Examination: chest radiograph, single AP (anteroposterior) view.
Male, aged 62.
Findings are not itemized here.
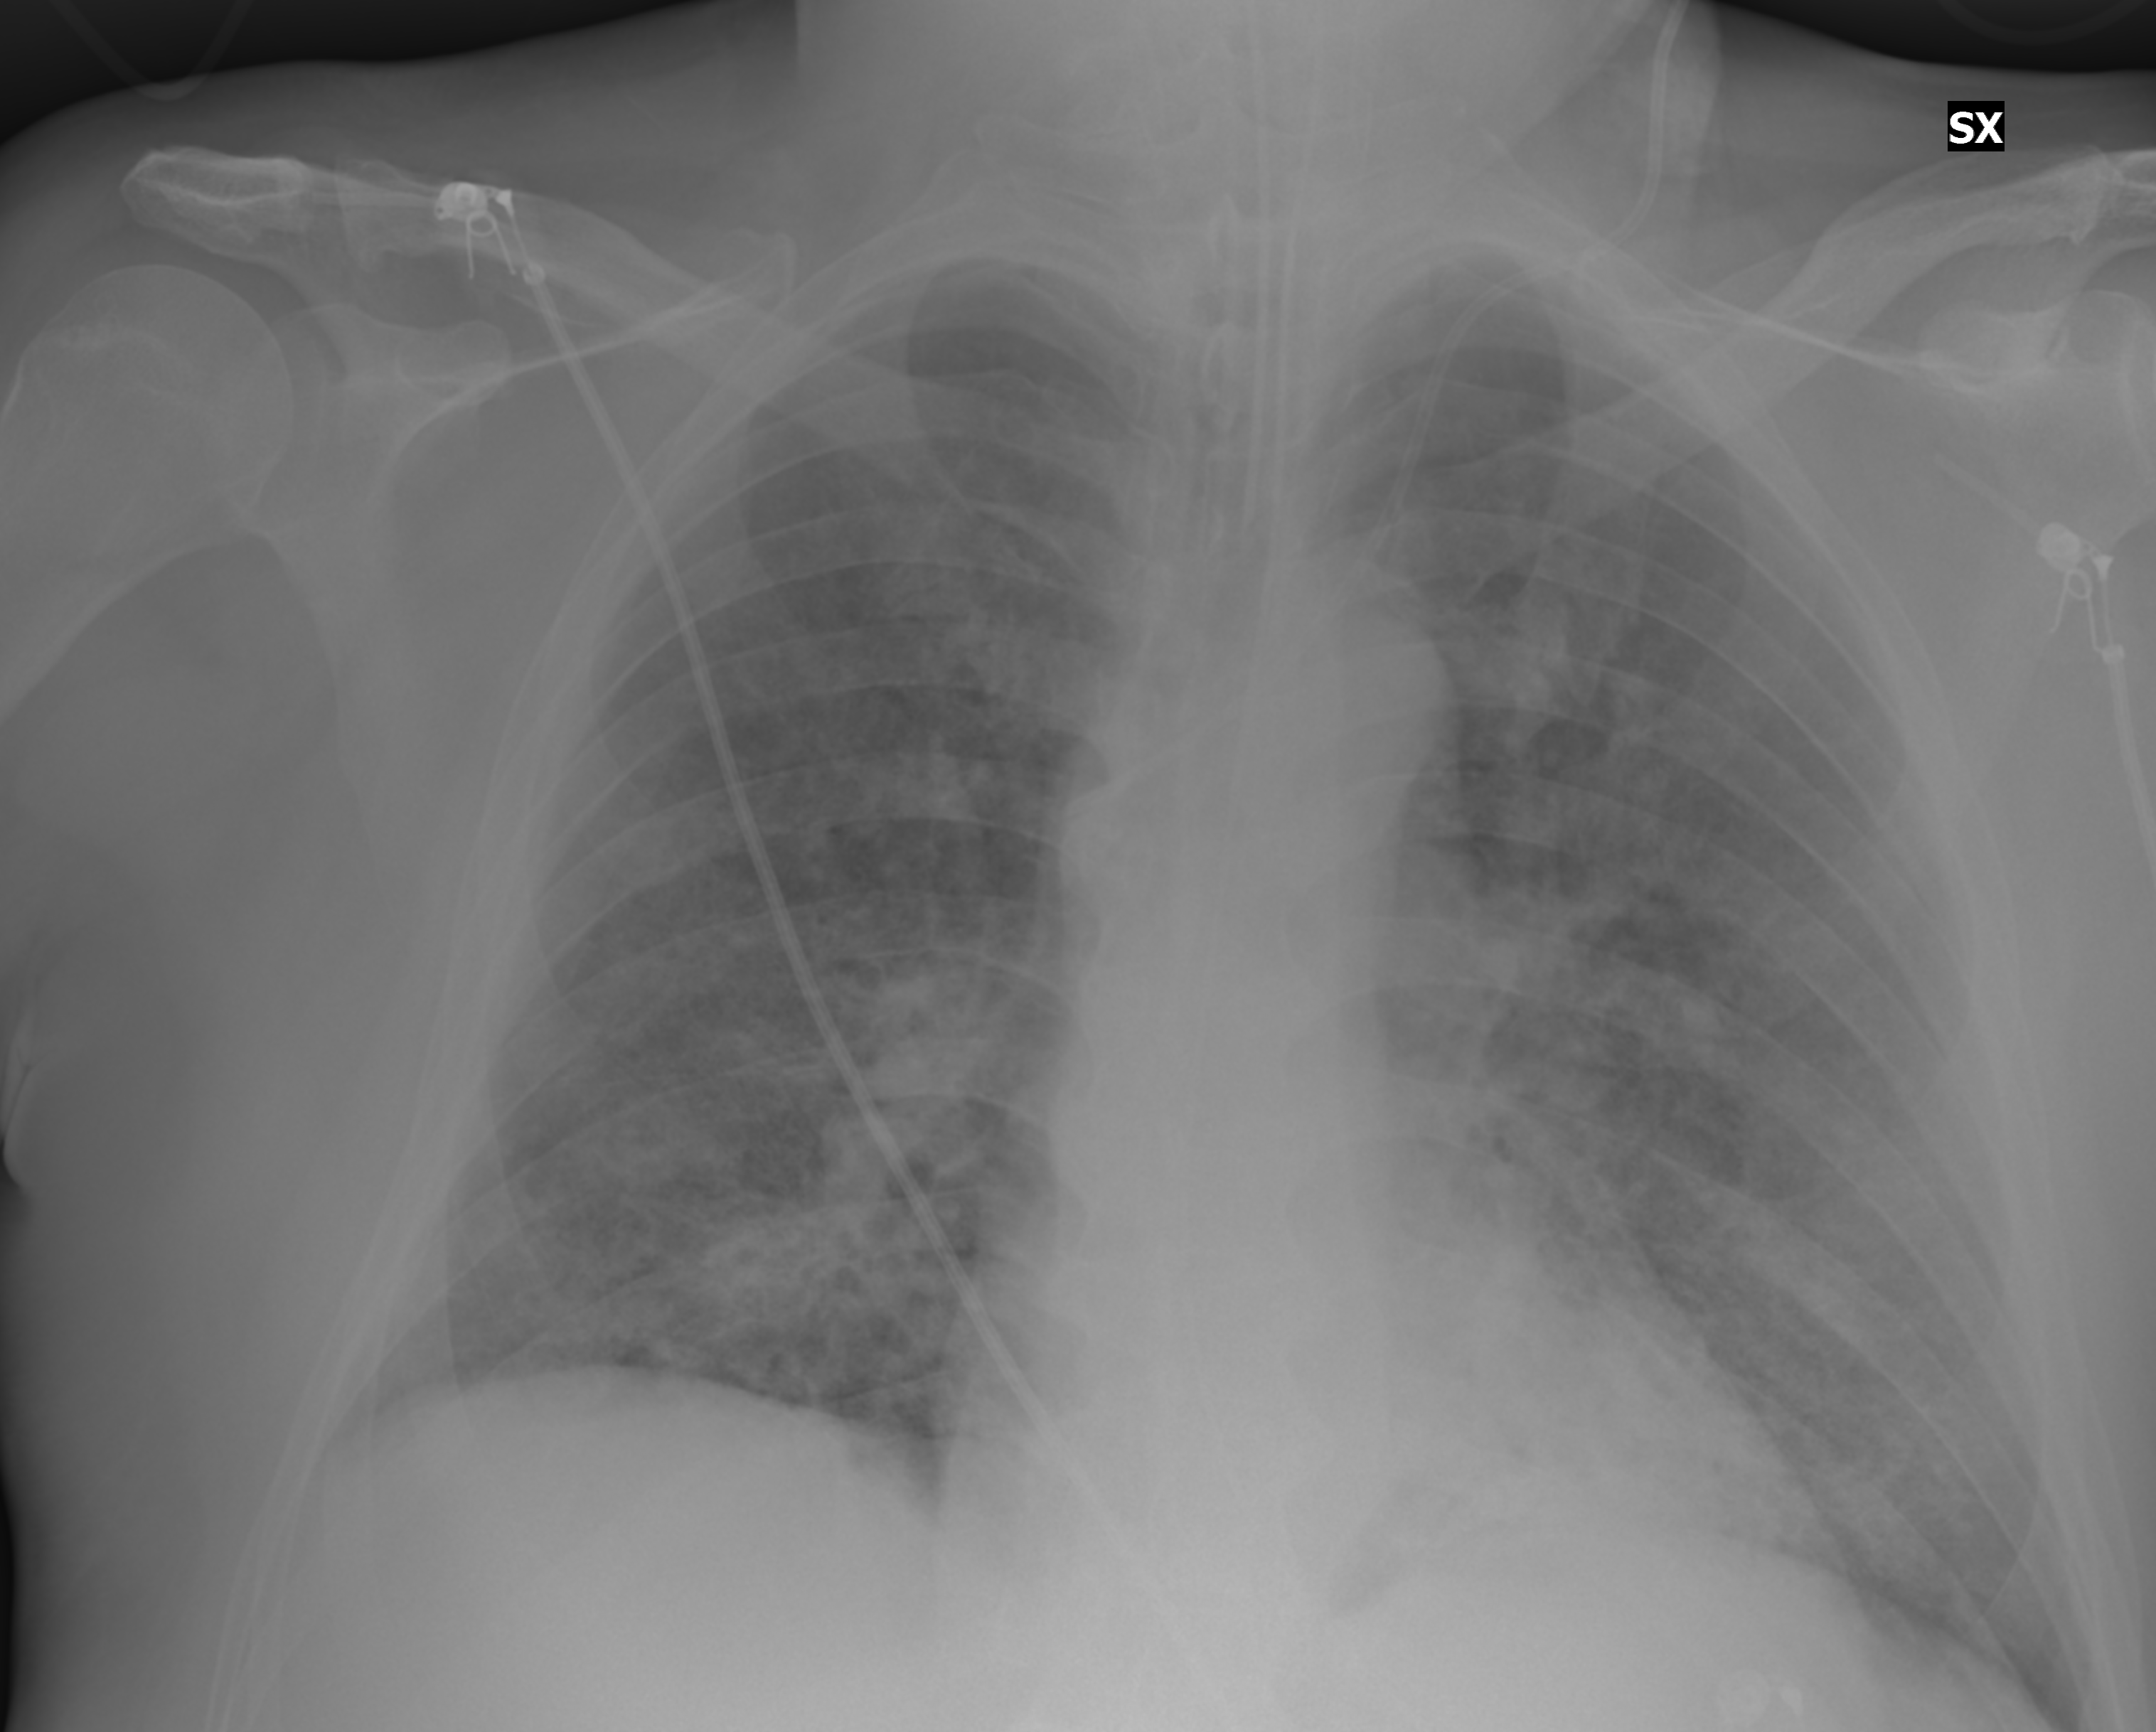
The patient tested positive for COVID-19 on a nasopharyngeal swab.